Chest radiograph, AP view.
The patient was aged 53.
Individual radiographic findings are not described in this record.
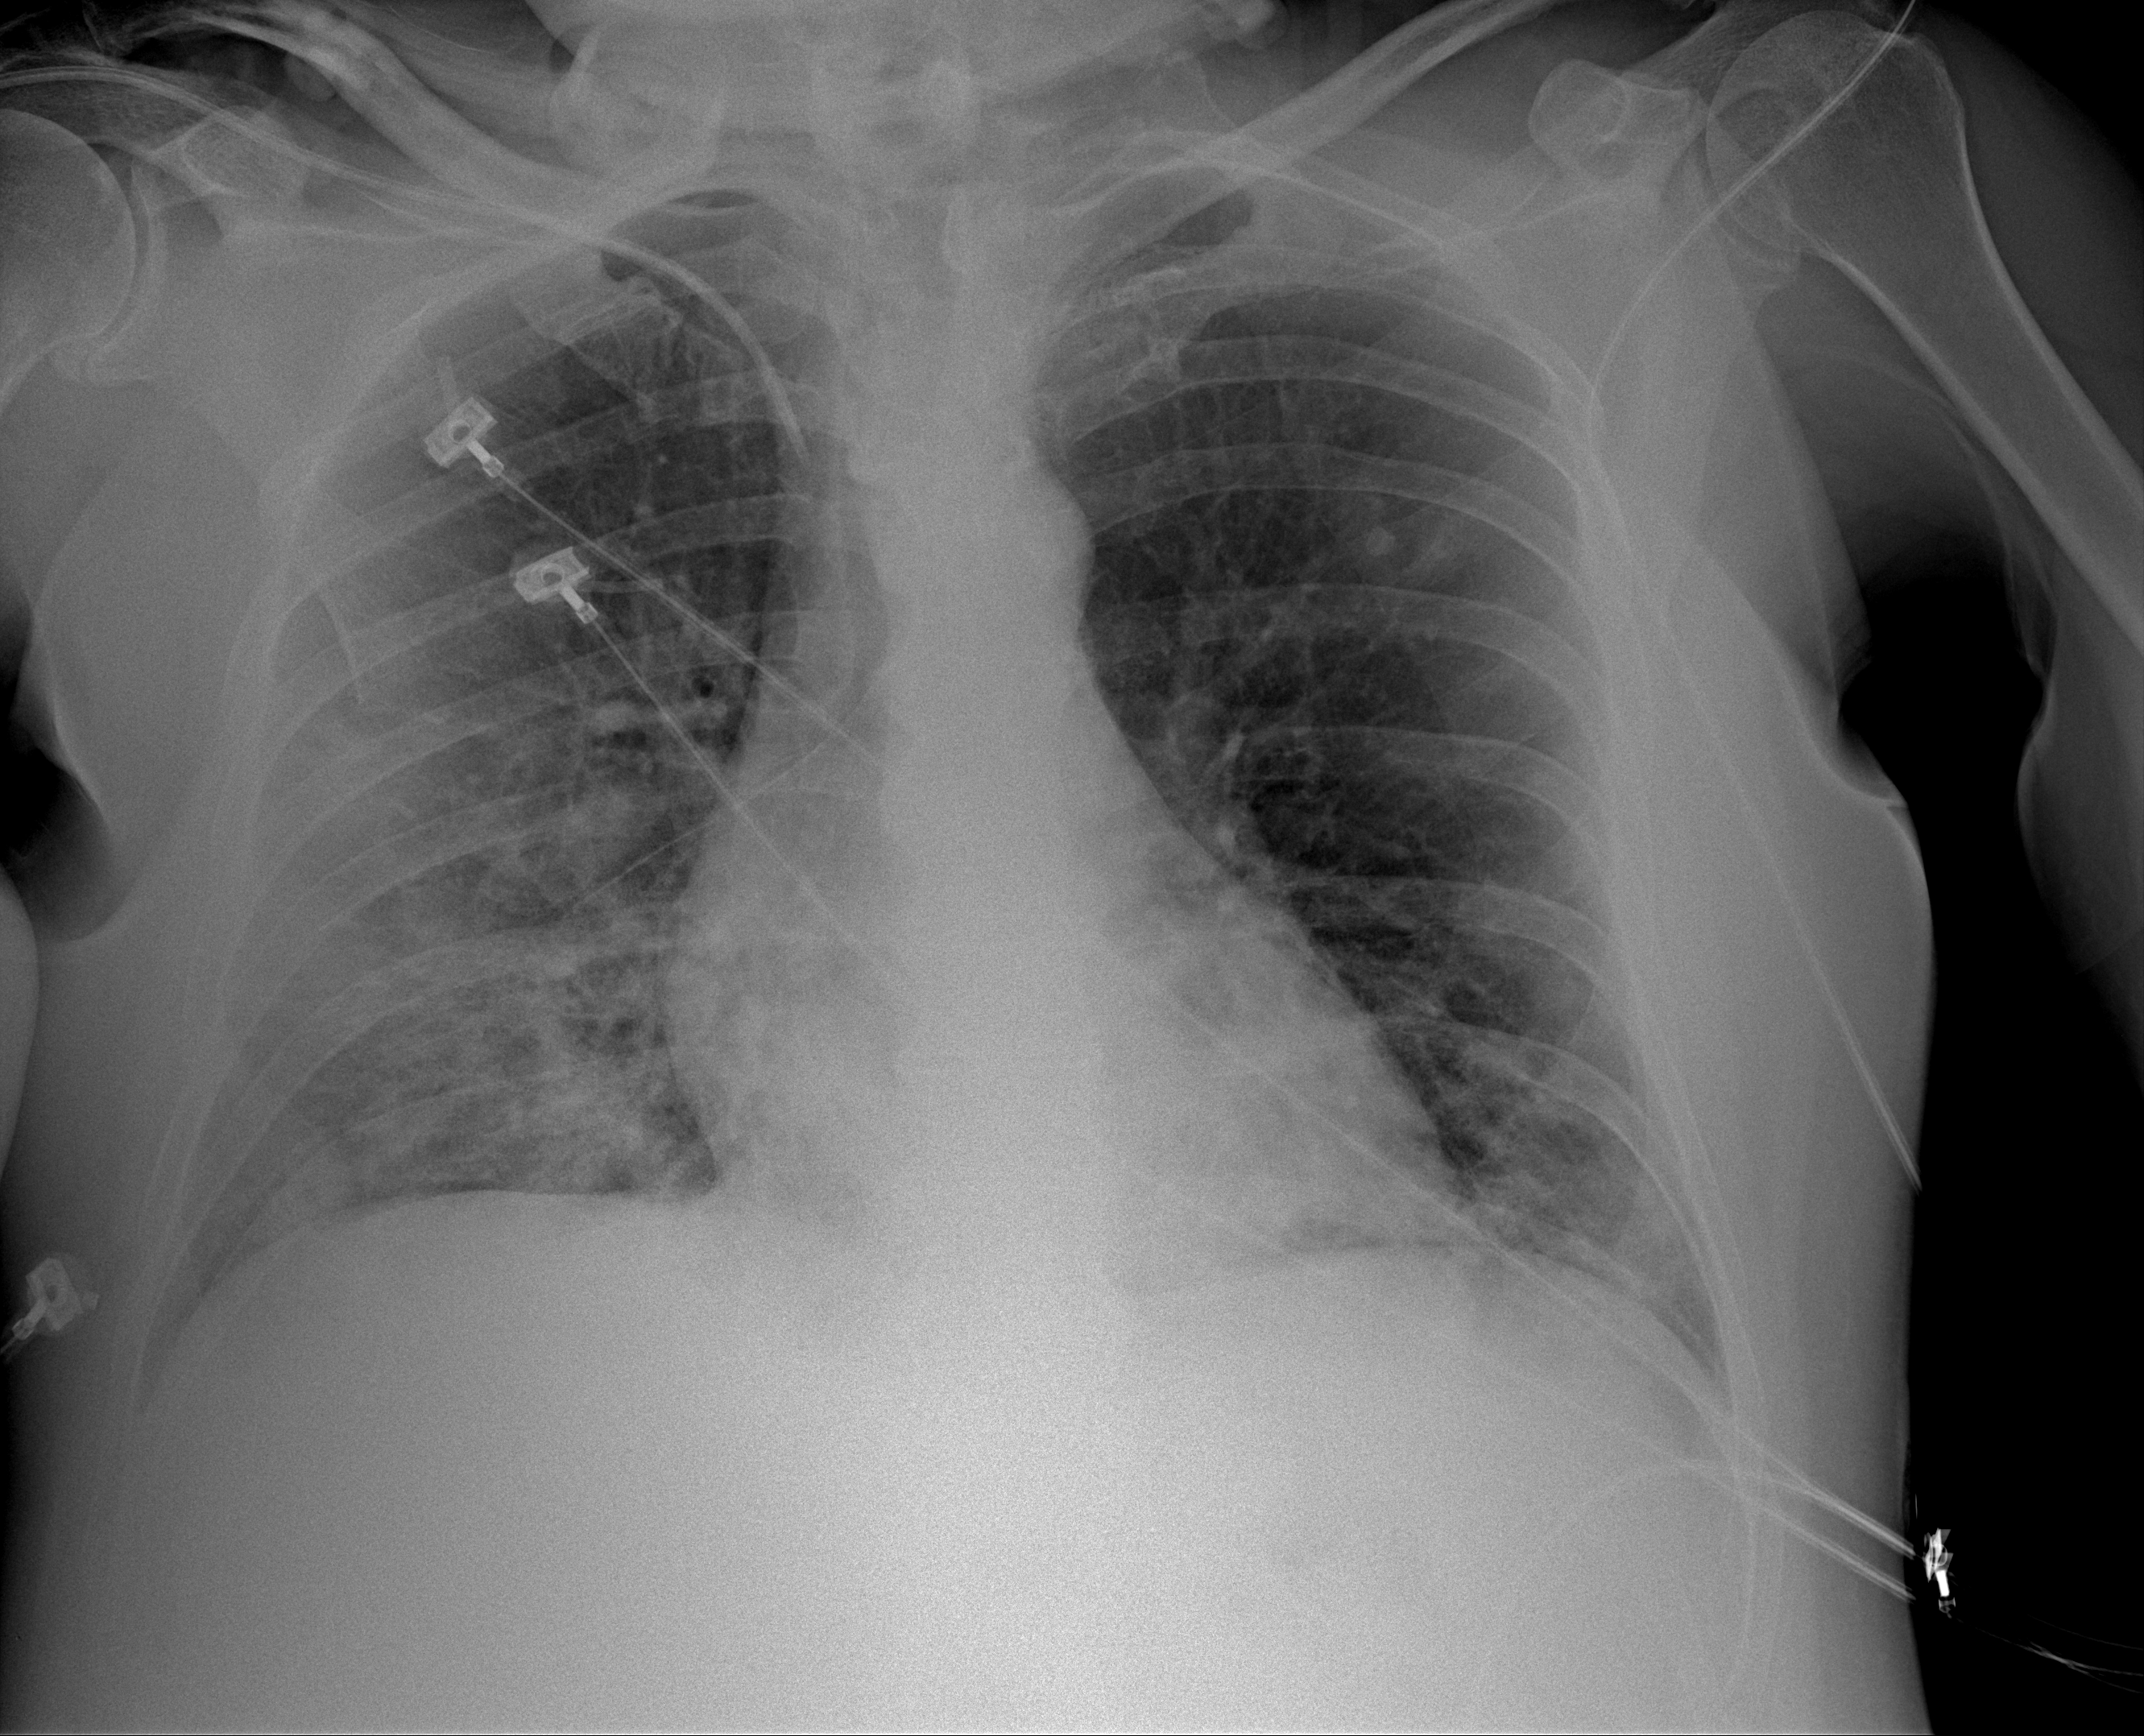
{"sex": "male", "covid19_swab": "positive", "radiologist_review": "radiological finding recorded"}